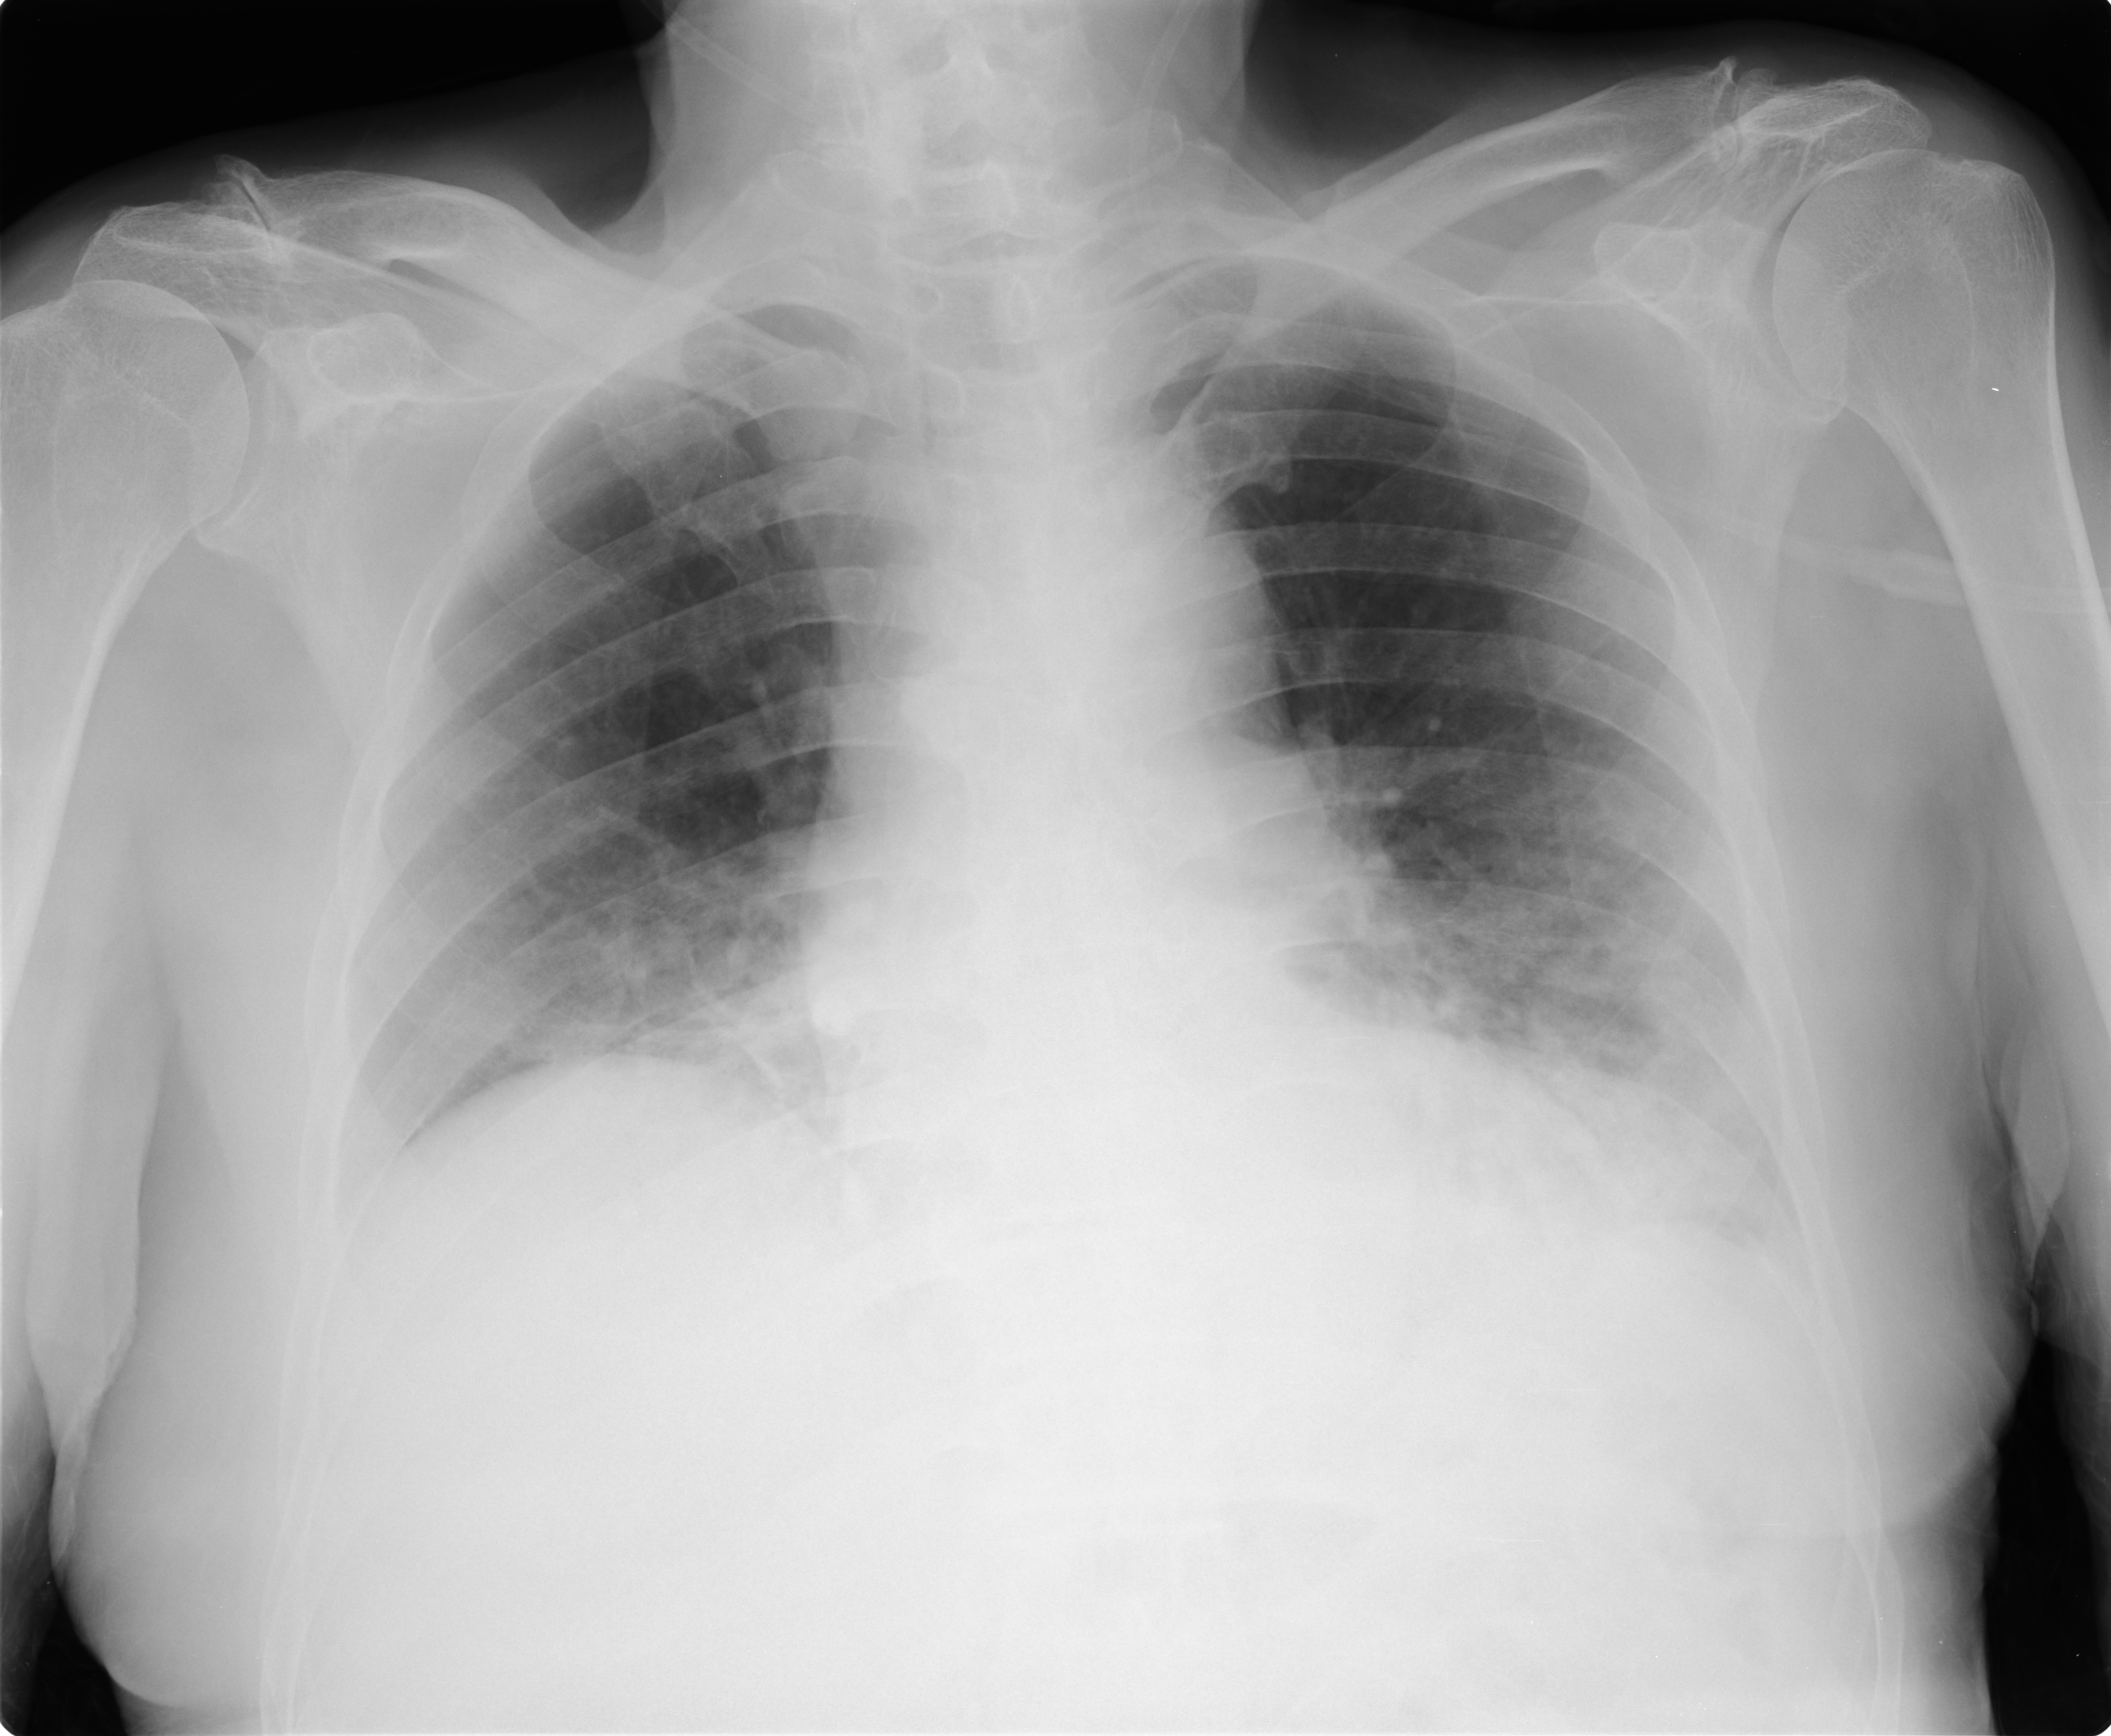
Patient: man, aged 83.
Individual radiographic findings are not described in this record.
Chest X-ray.
Radiologists recorded an abnormal finding.
The patient tested negative for COVID-19 on a nasopharyngeal swab.